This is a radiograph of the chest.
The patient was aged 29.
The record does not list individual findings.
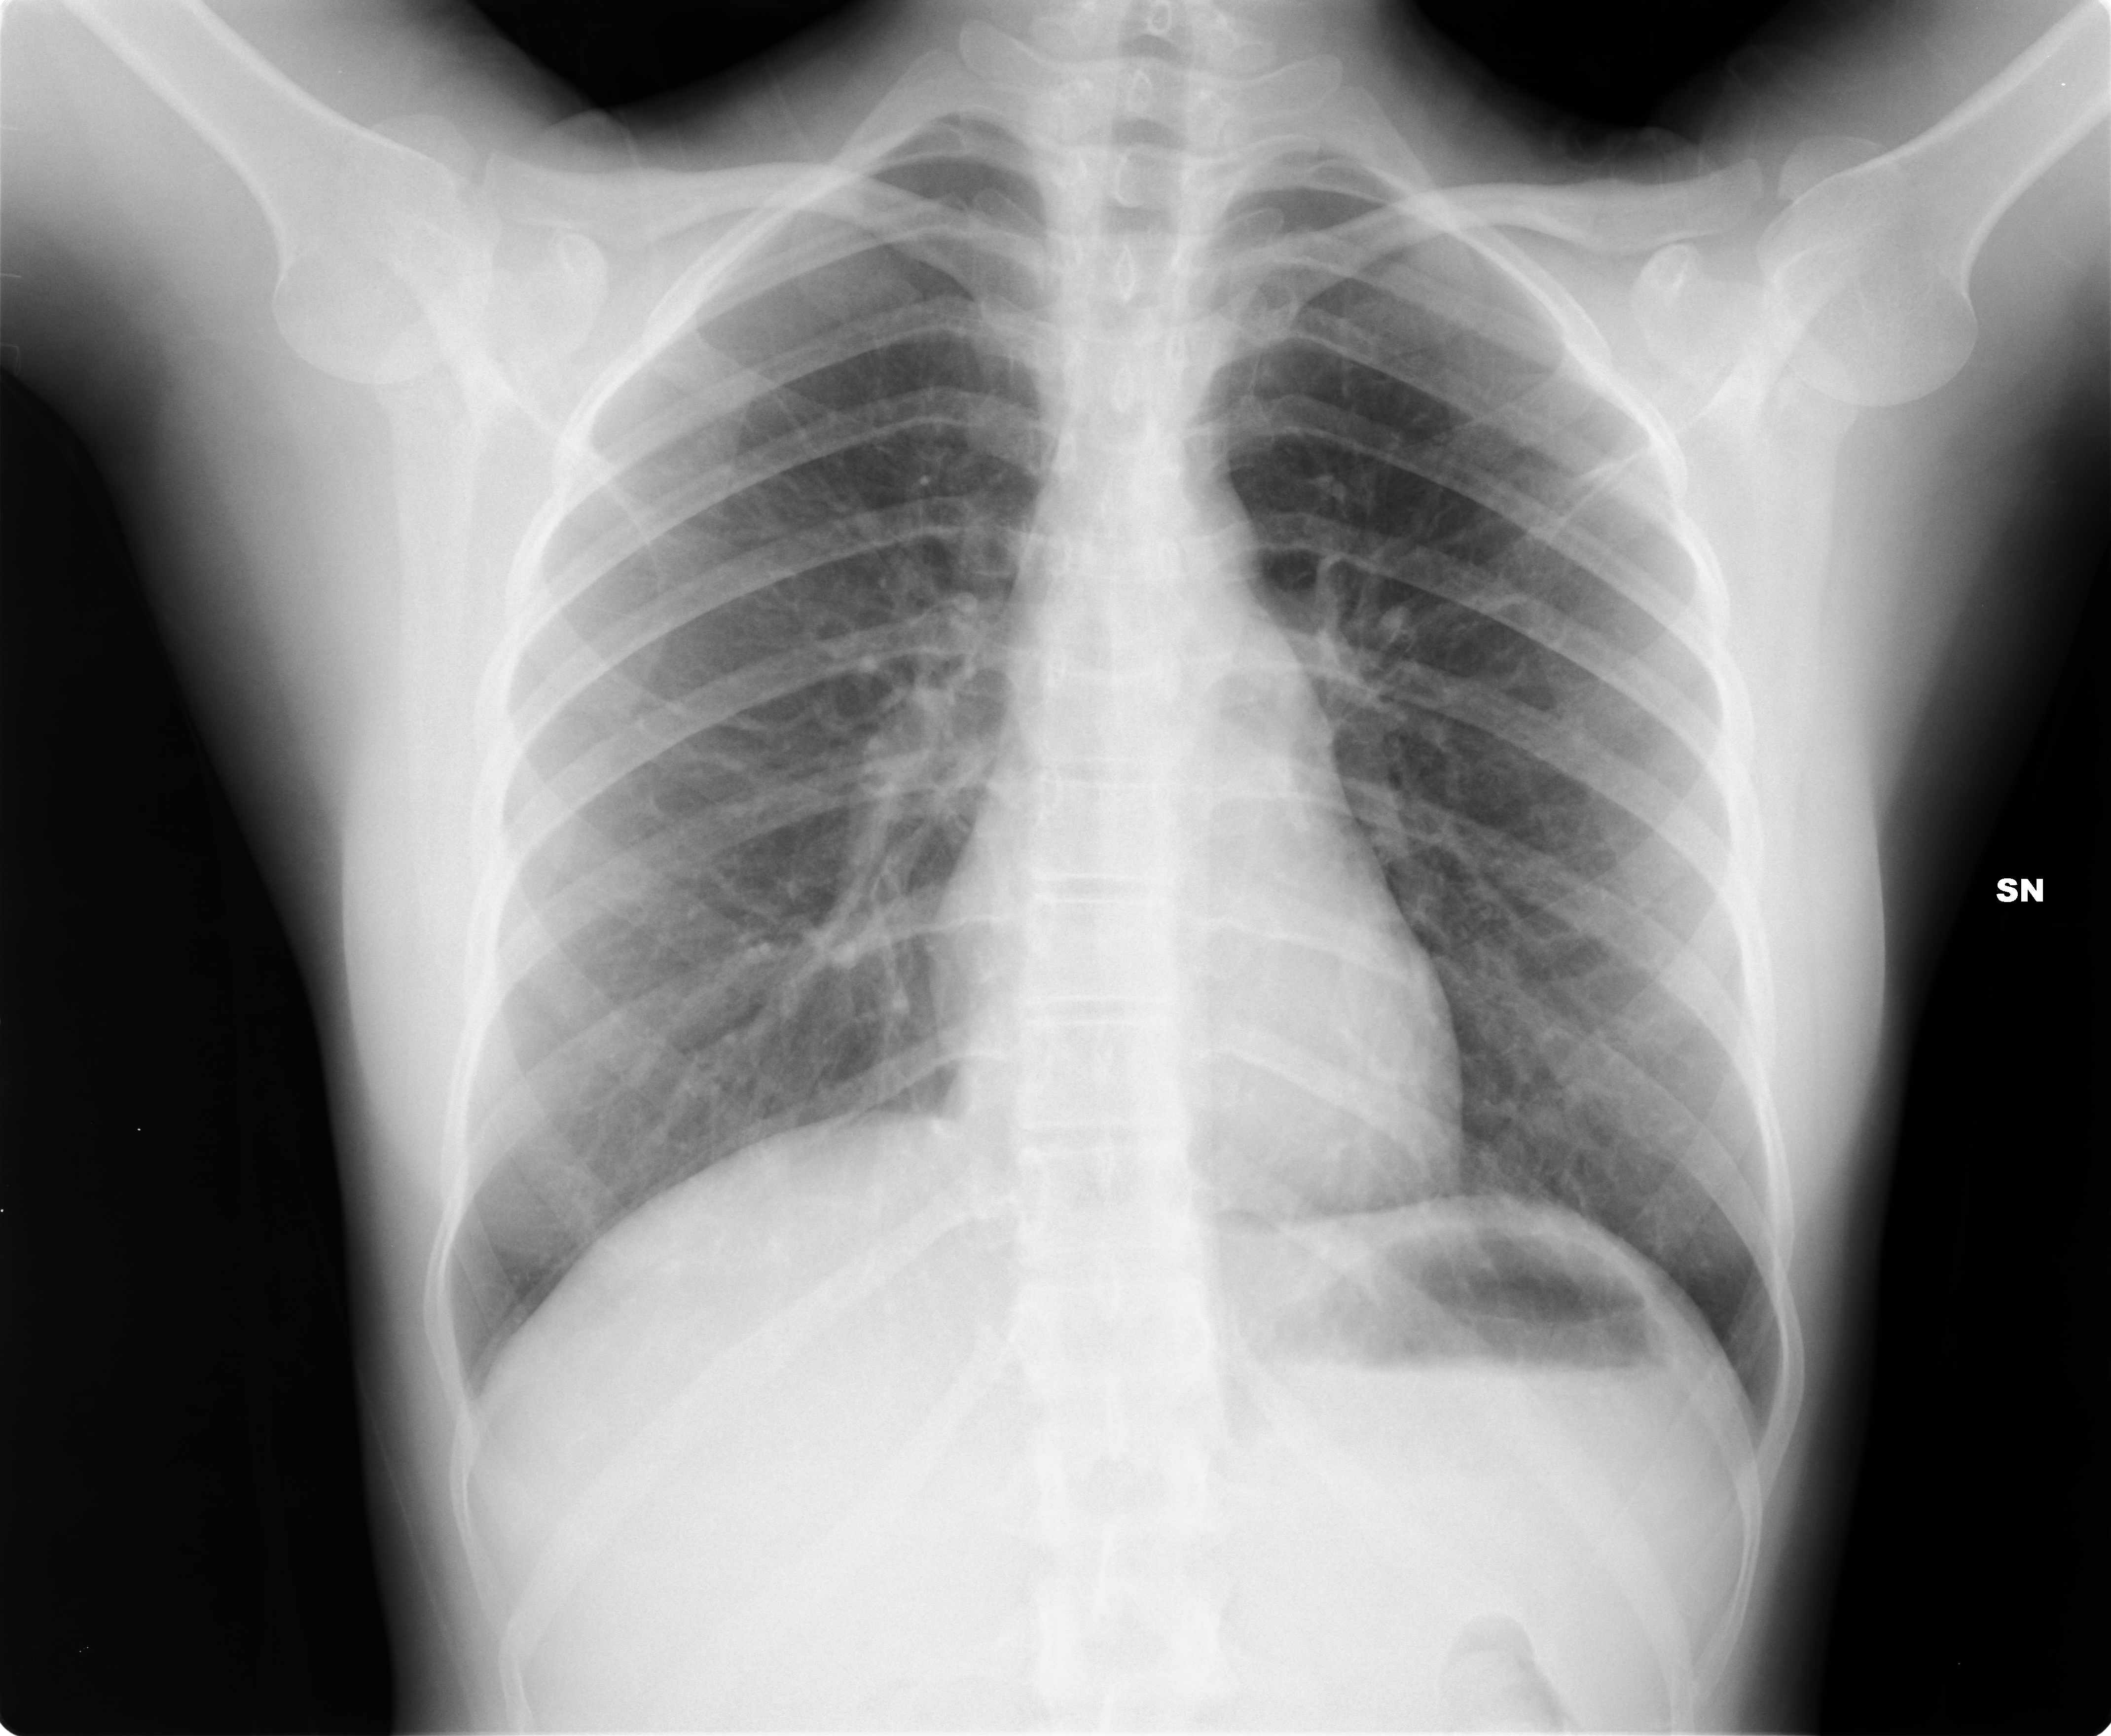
Patient sex: female
SARS-CoV-2 swab result: positive
Radiologists' label: no apparent lung pathology